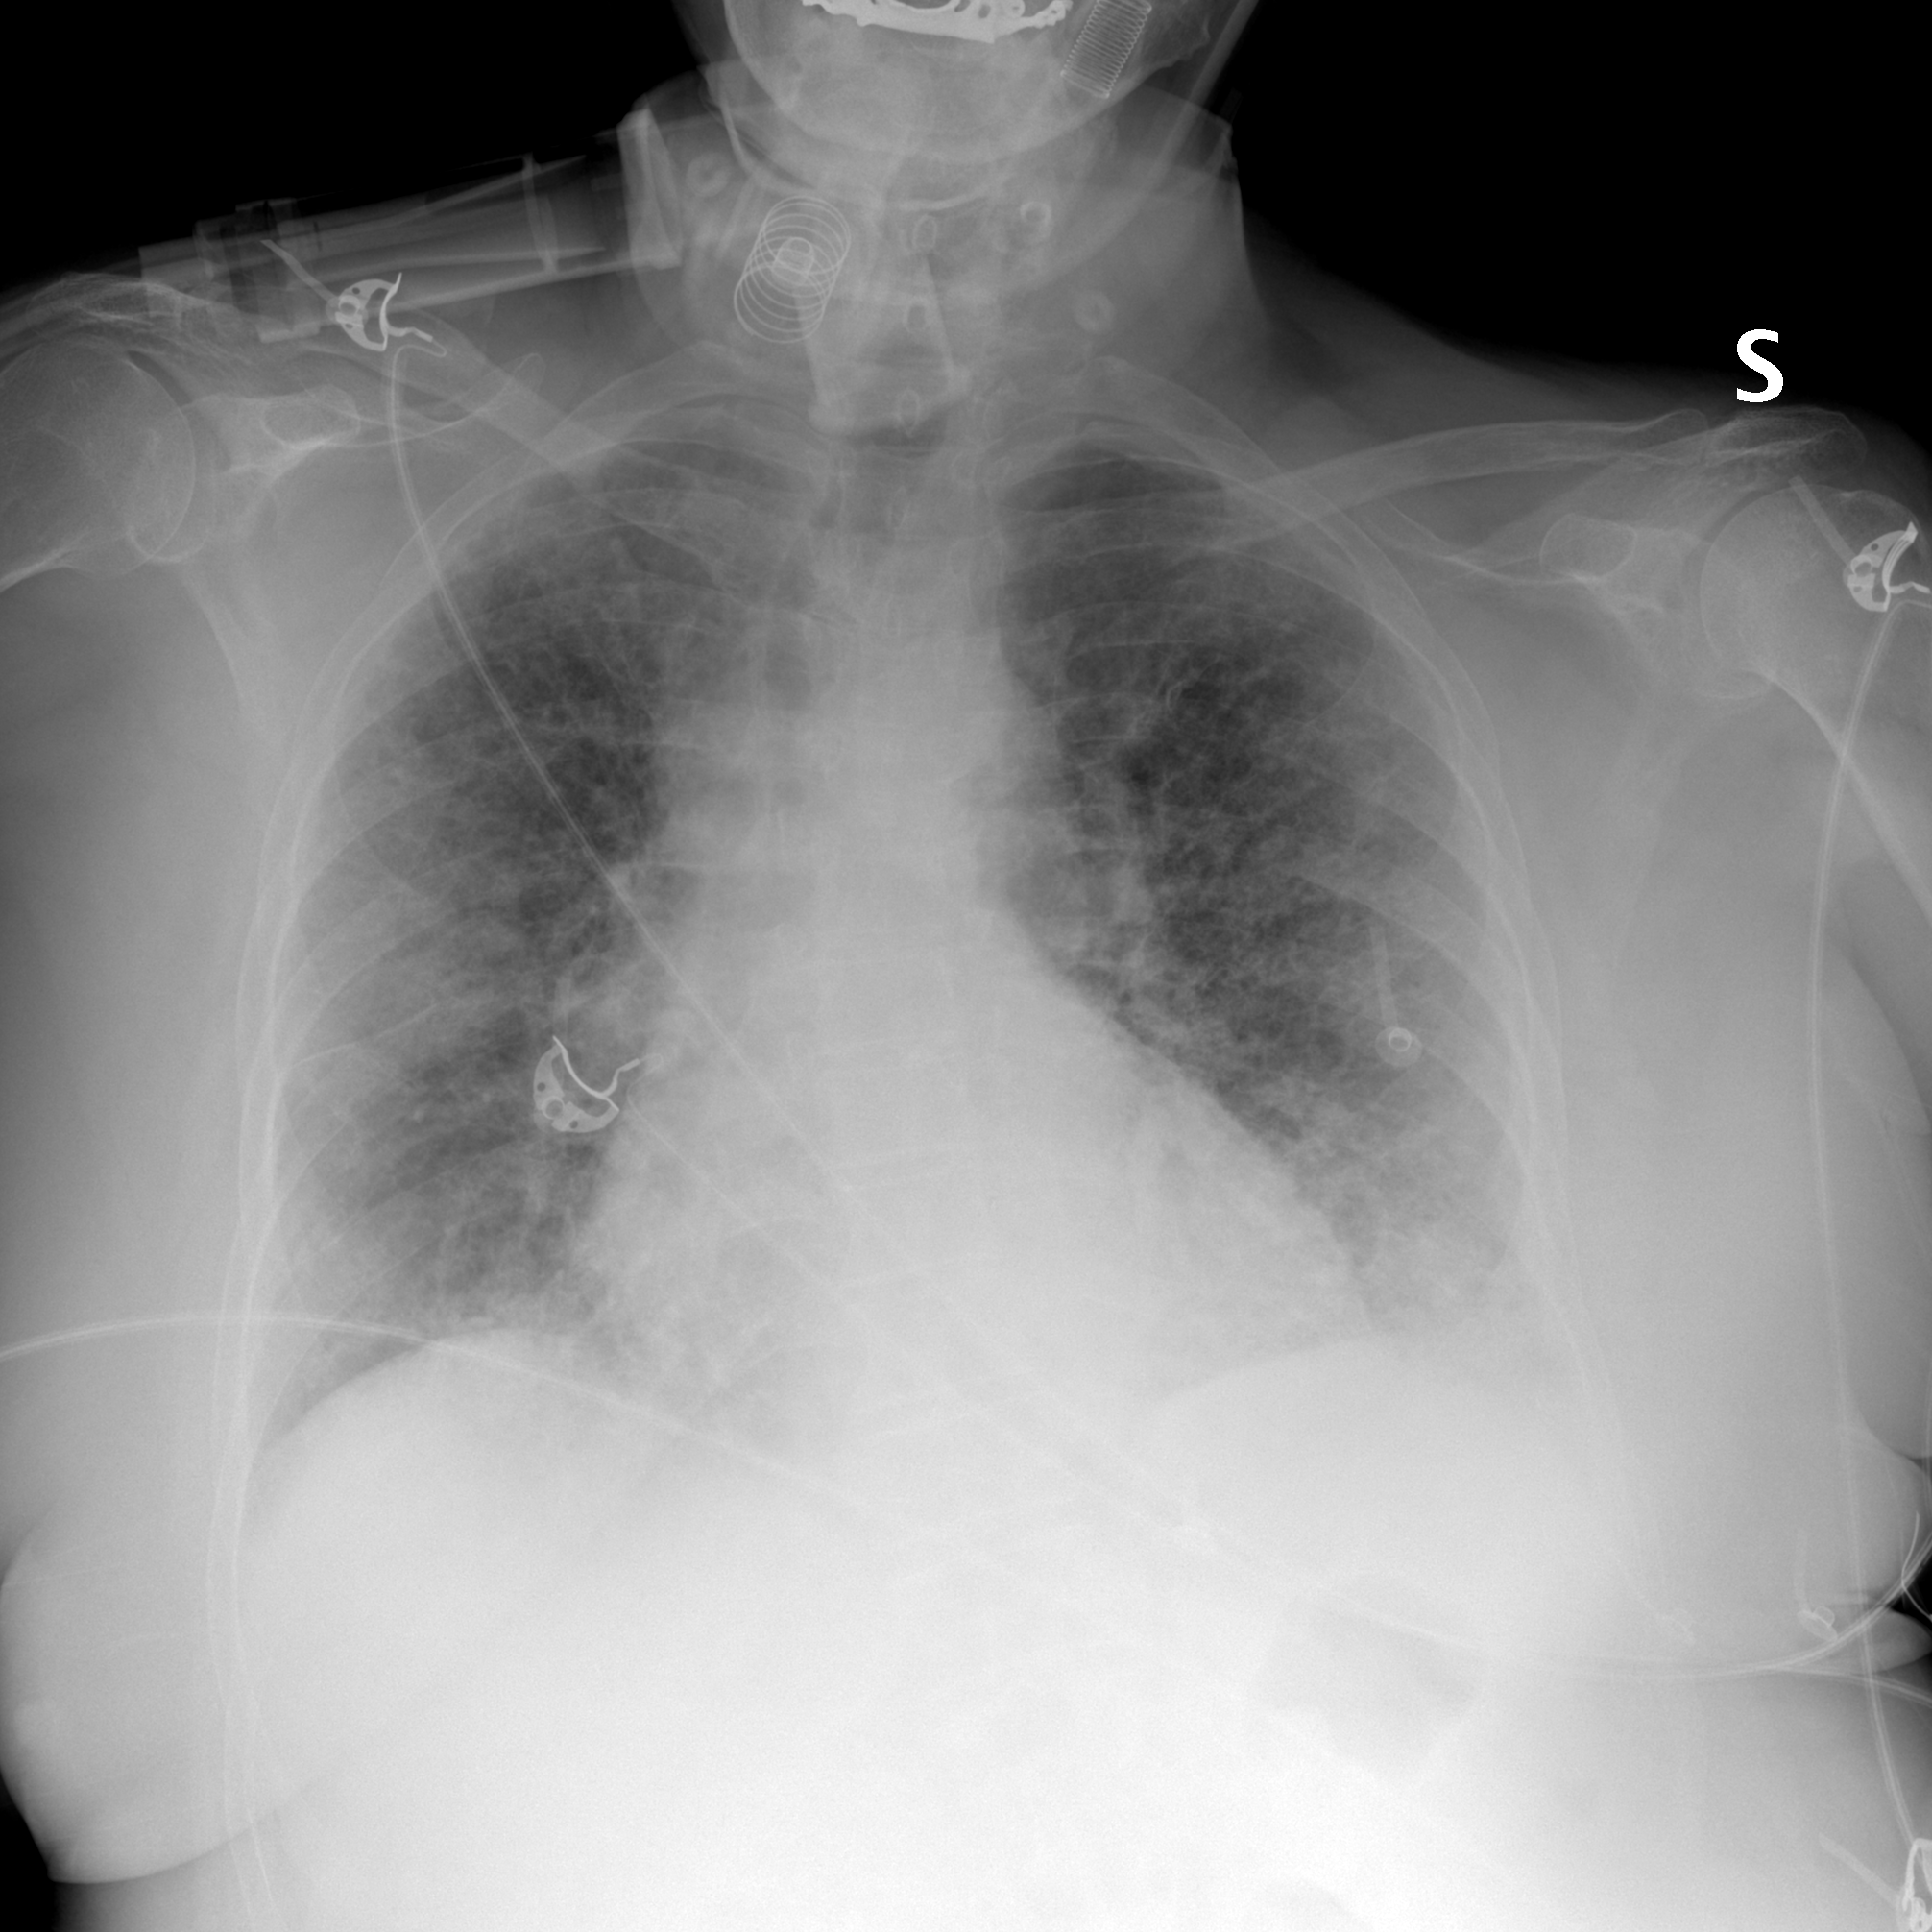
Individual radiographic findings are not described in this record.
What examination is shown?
Examination: chest radiograph, single AP view.
The patient's COVID-19 swab test came back positive.